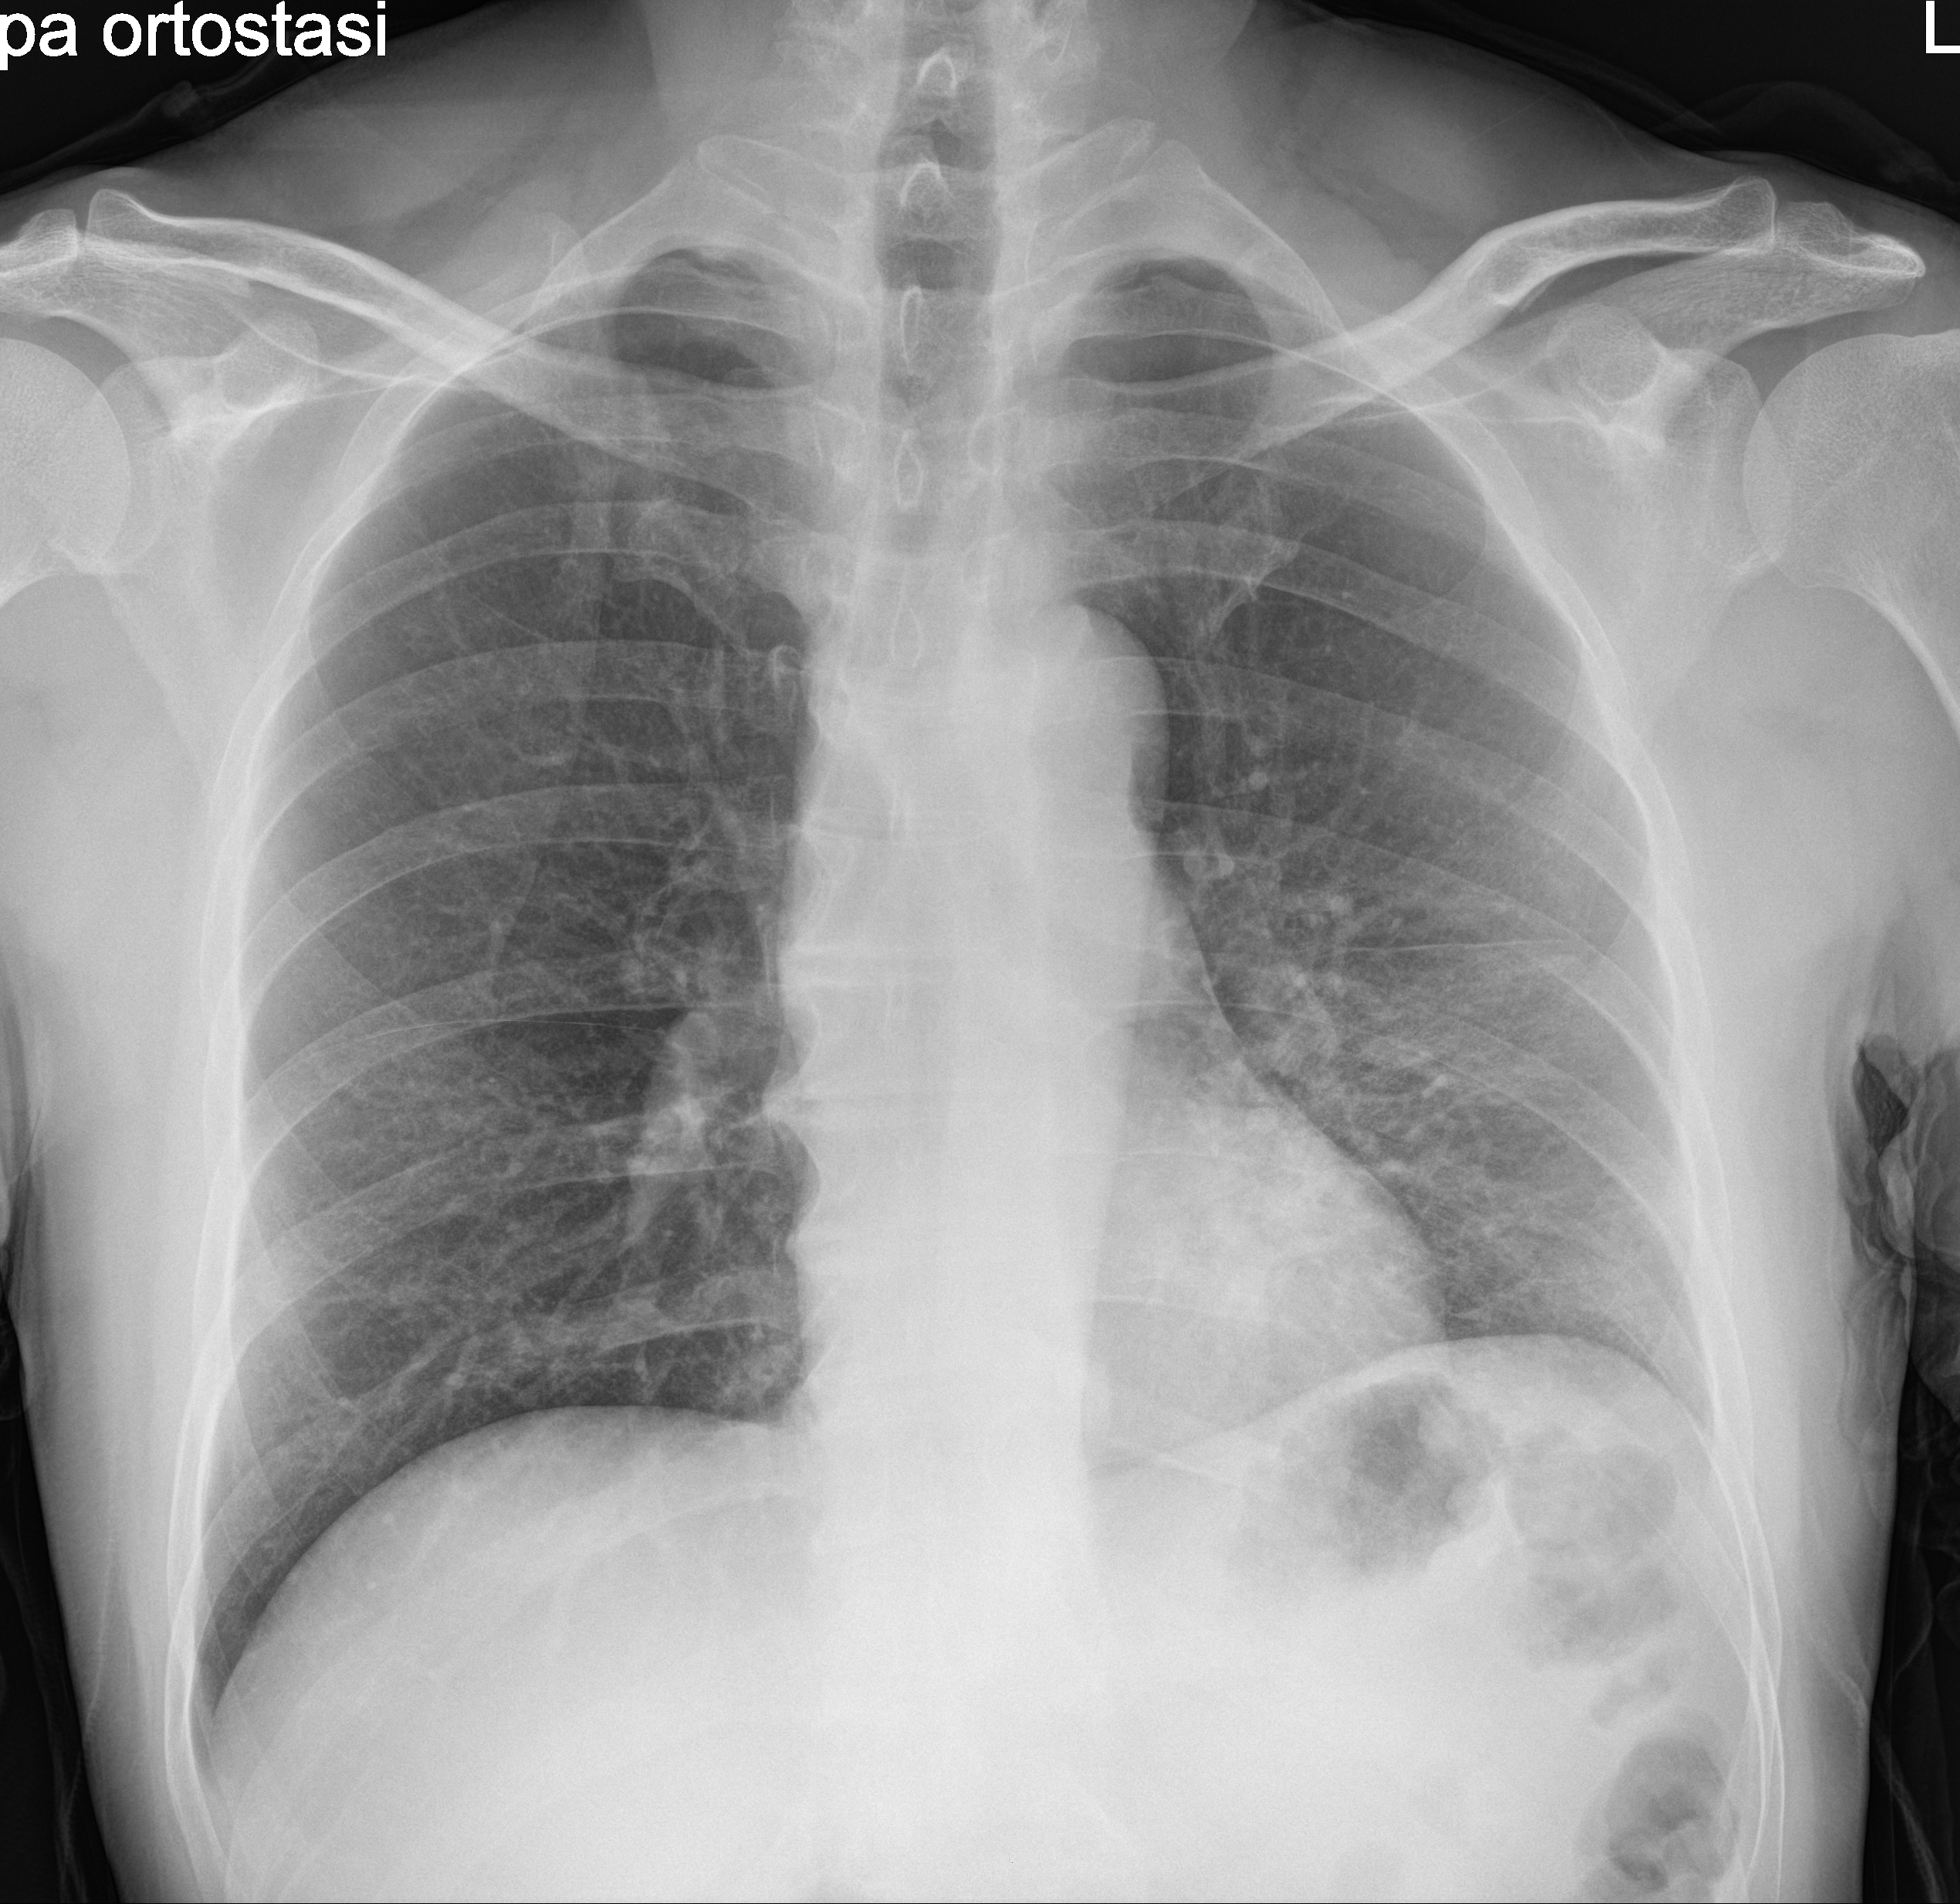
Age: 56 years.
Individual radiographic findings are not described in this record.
Examination: chest radiograph
Projection: PA (posteroanterior)
Sex: male
COVID-19 swab: positive